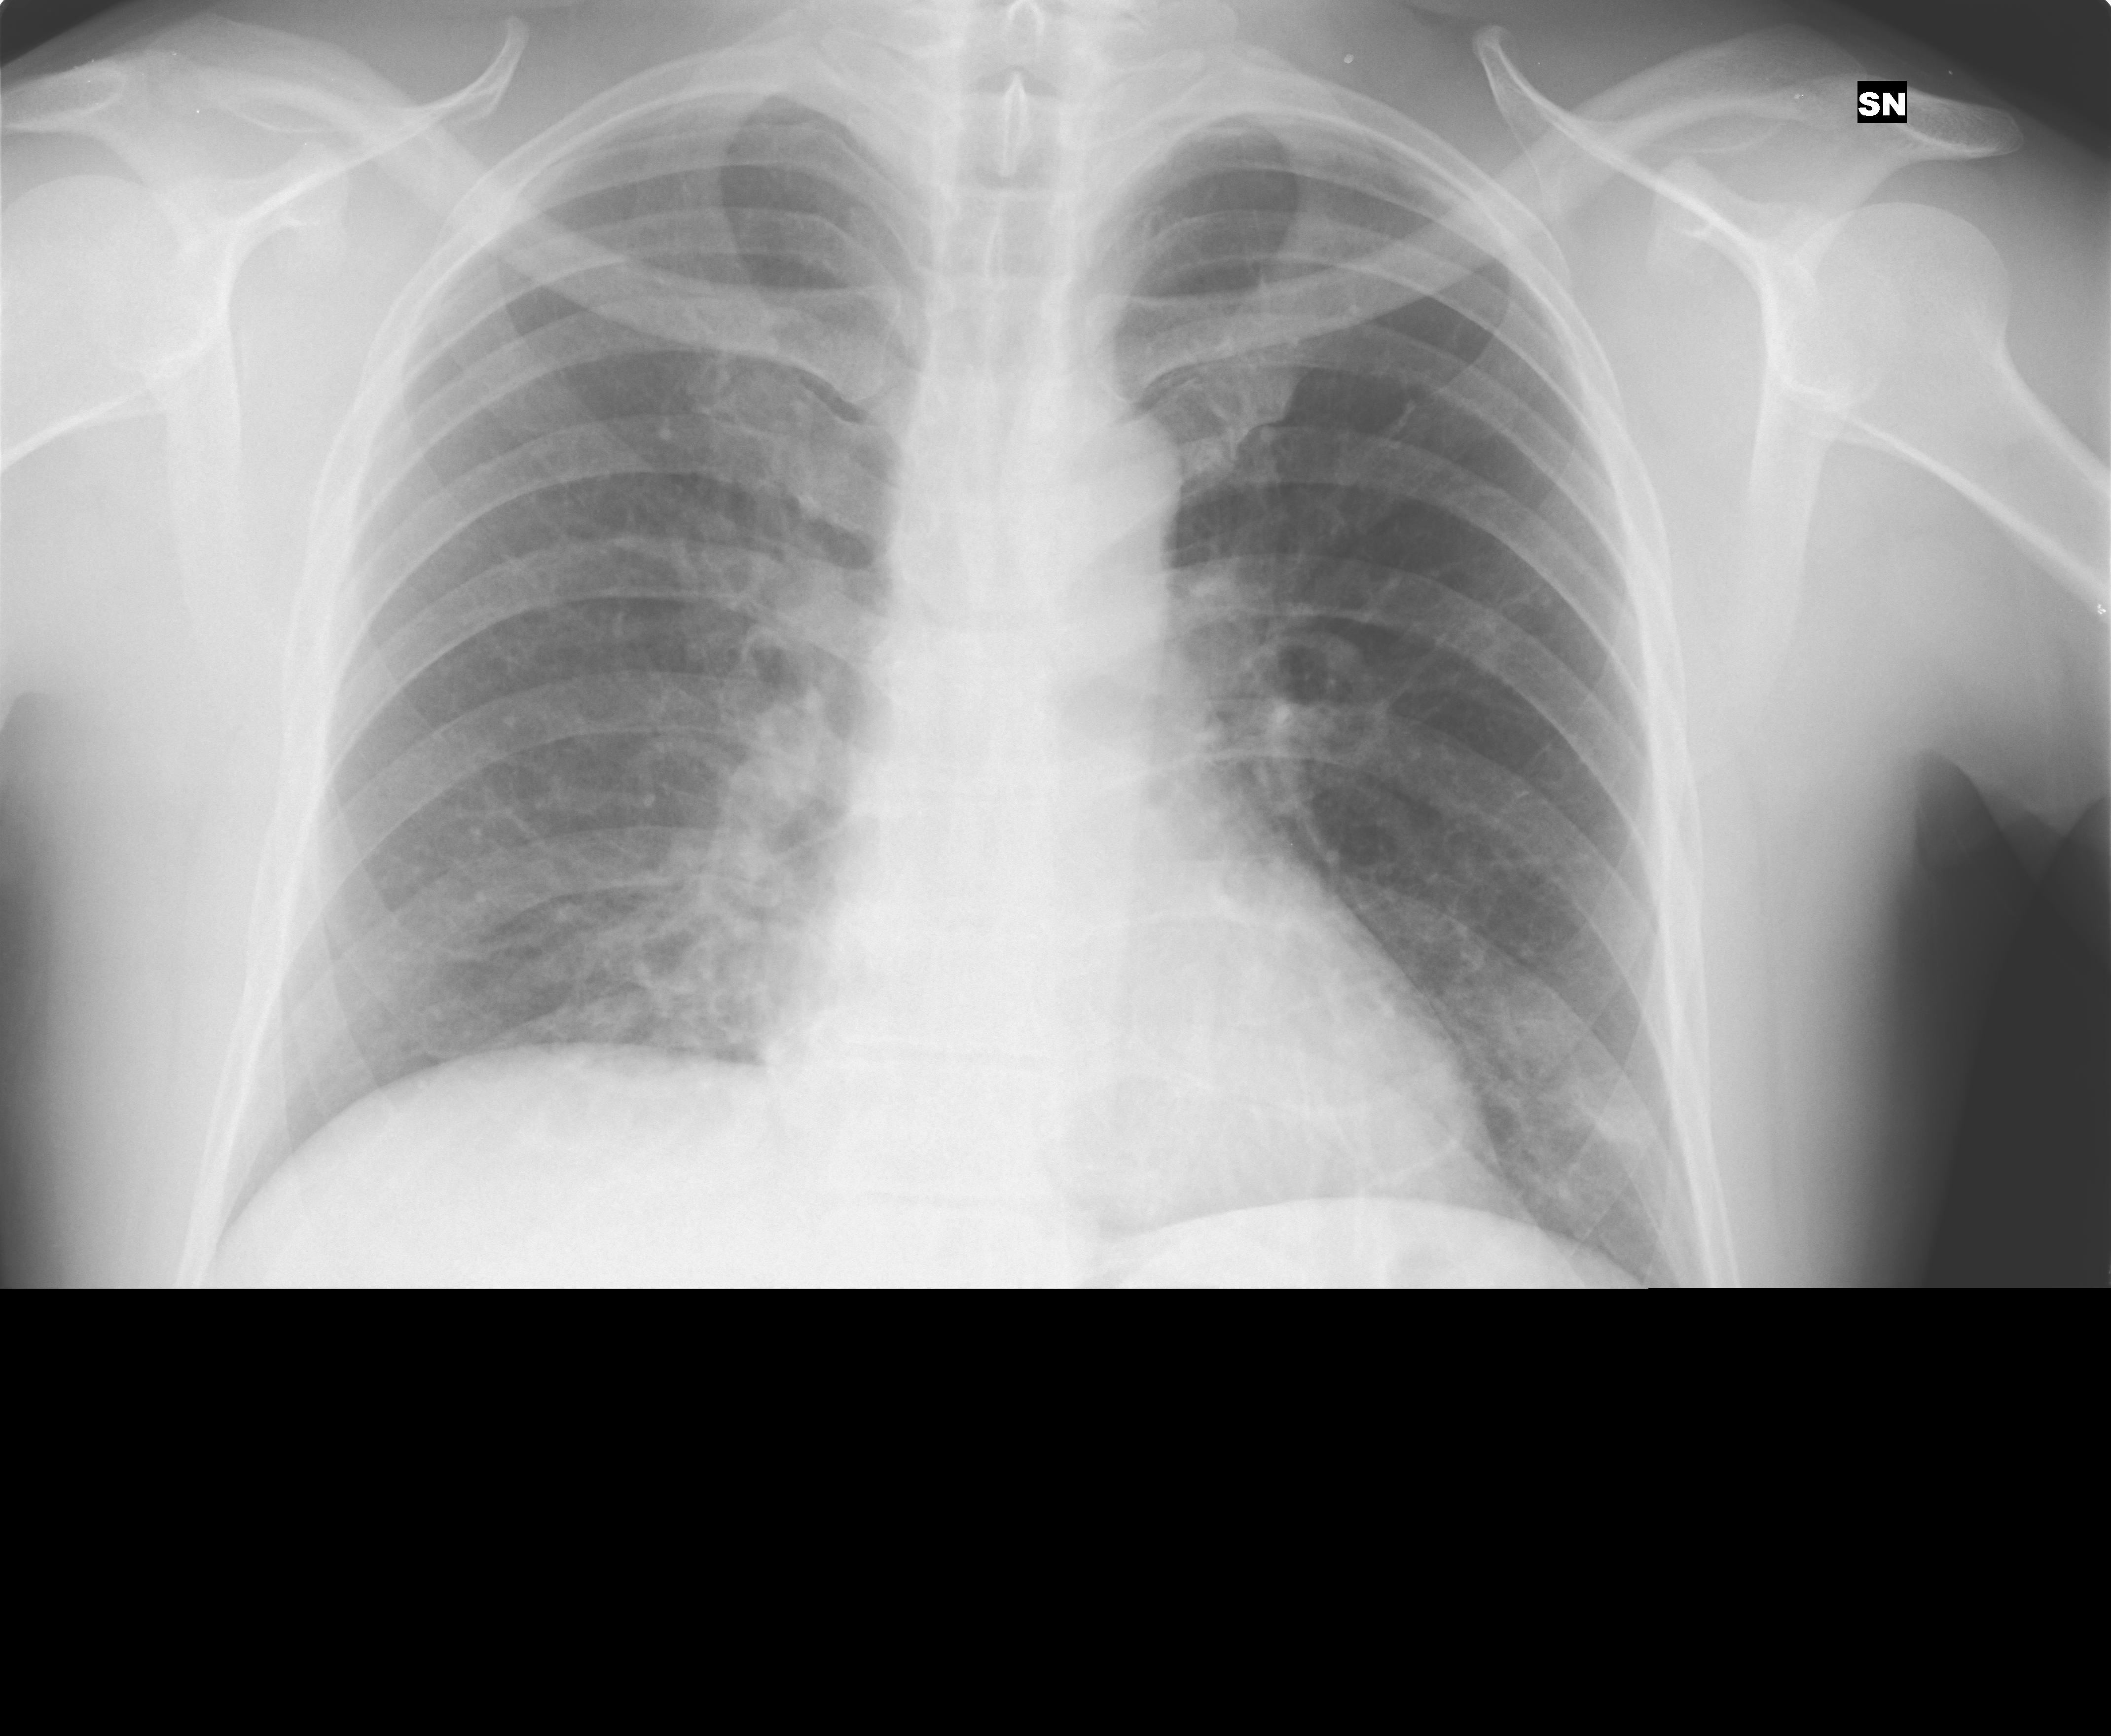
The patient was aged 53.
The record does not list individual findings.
{
  "exam": "chest X-ray",
  "sex": "male",
  "radiologist_review": "abnormal finding present",
  "covid19_swab": "positive (virus detected)"
}